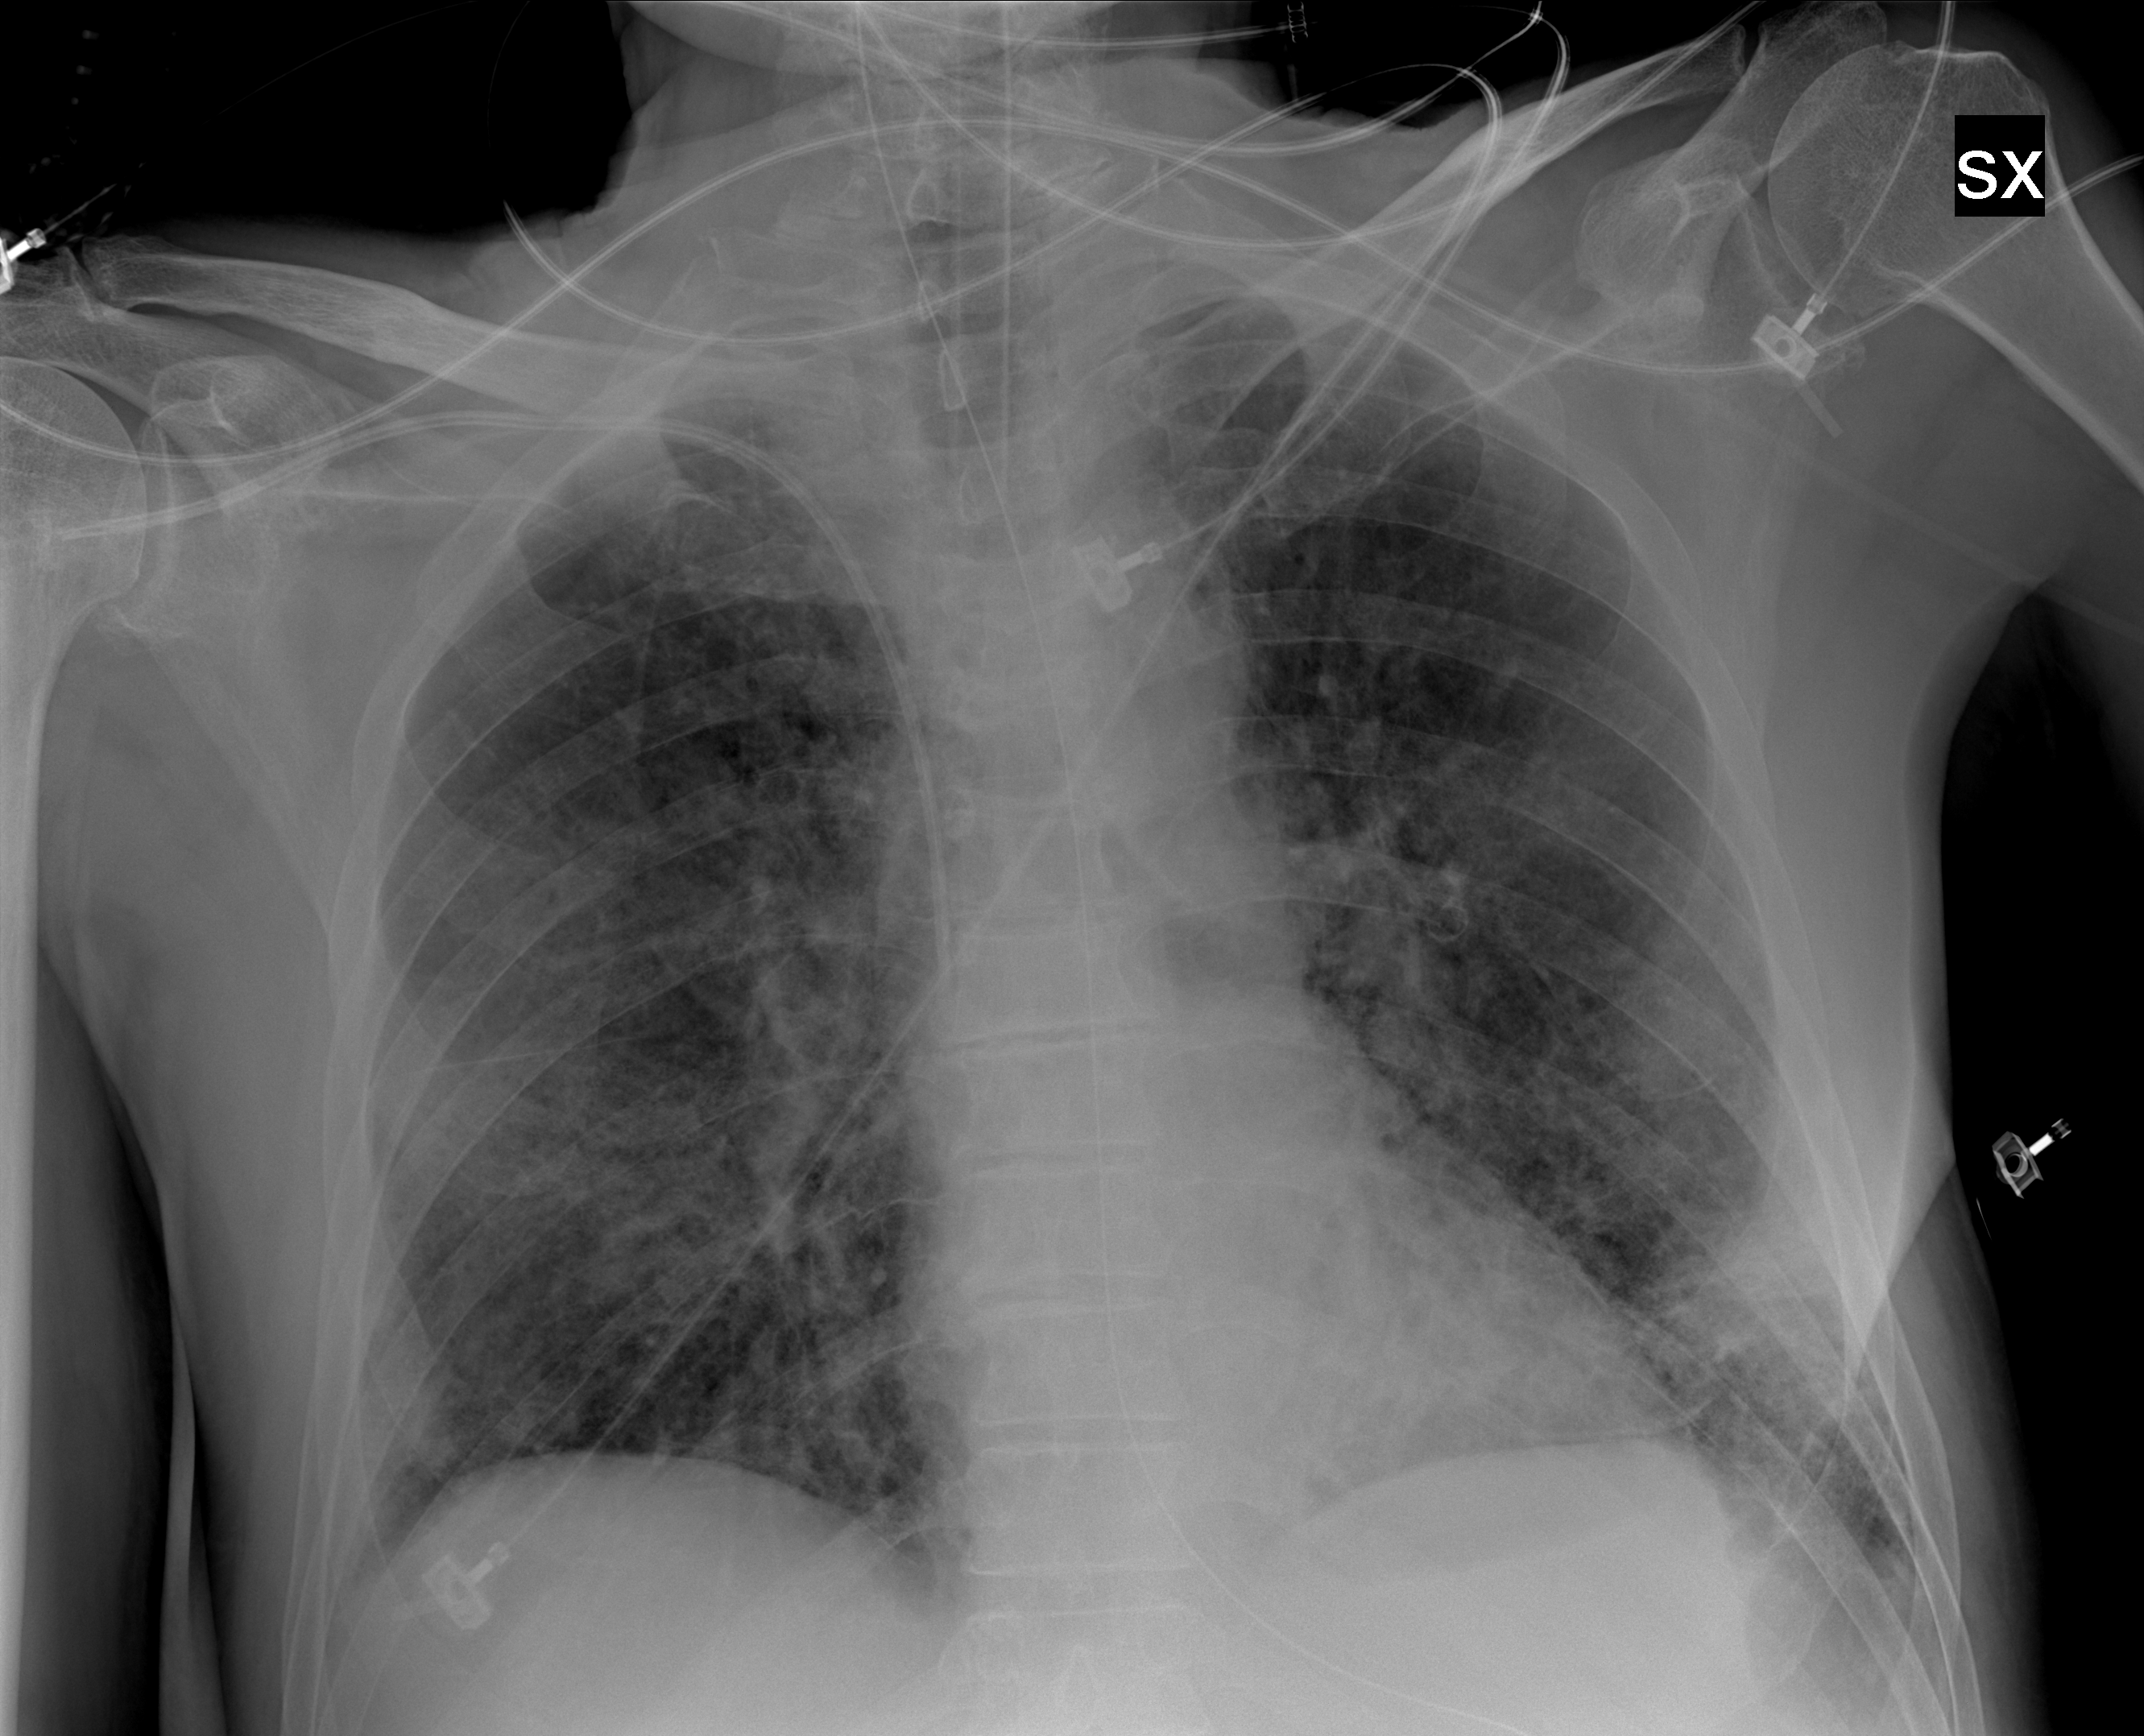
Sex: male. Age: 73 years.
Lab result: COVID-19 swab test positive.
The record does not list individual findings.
Chest radiograph, anteroposterior (AP) view.
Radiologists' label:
Radiological finding recorded.